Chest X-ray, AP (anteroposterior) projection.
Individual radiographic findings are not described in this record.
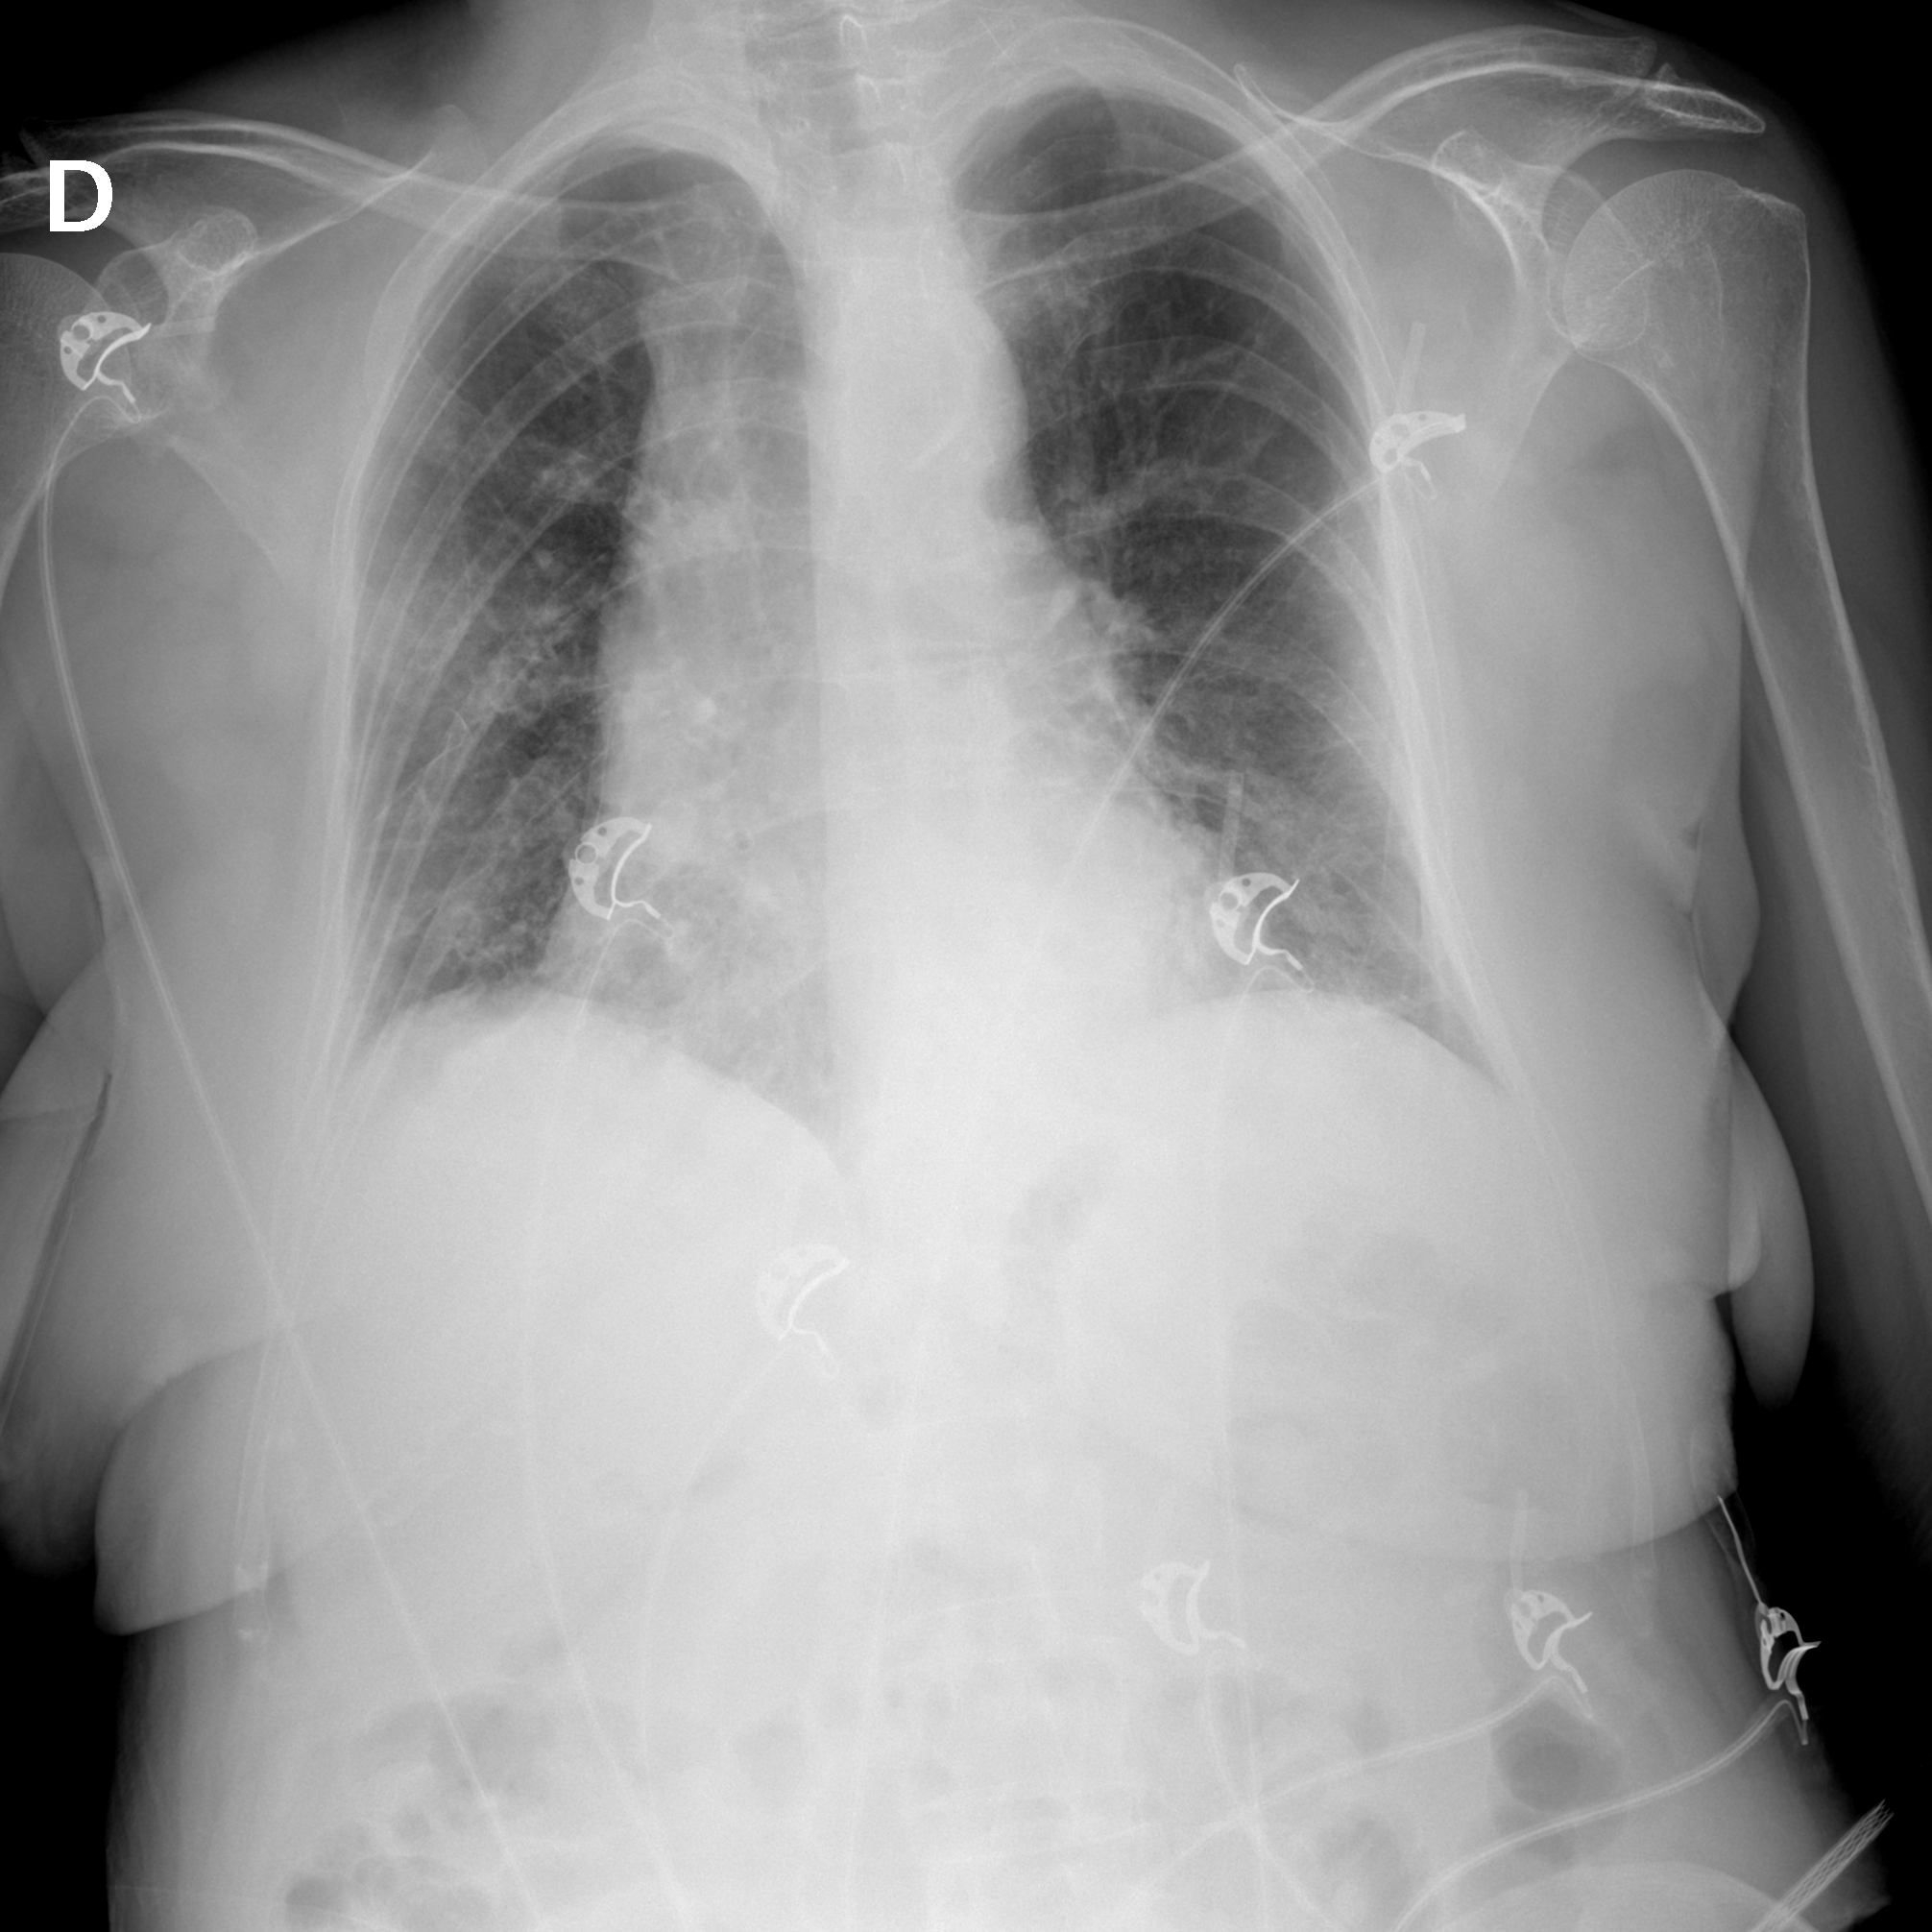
The patient tested positive for COVID-19 on a nasopharyngeal swab.